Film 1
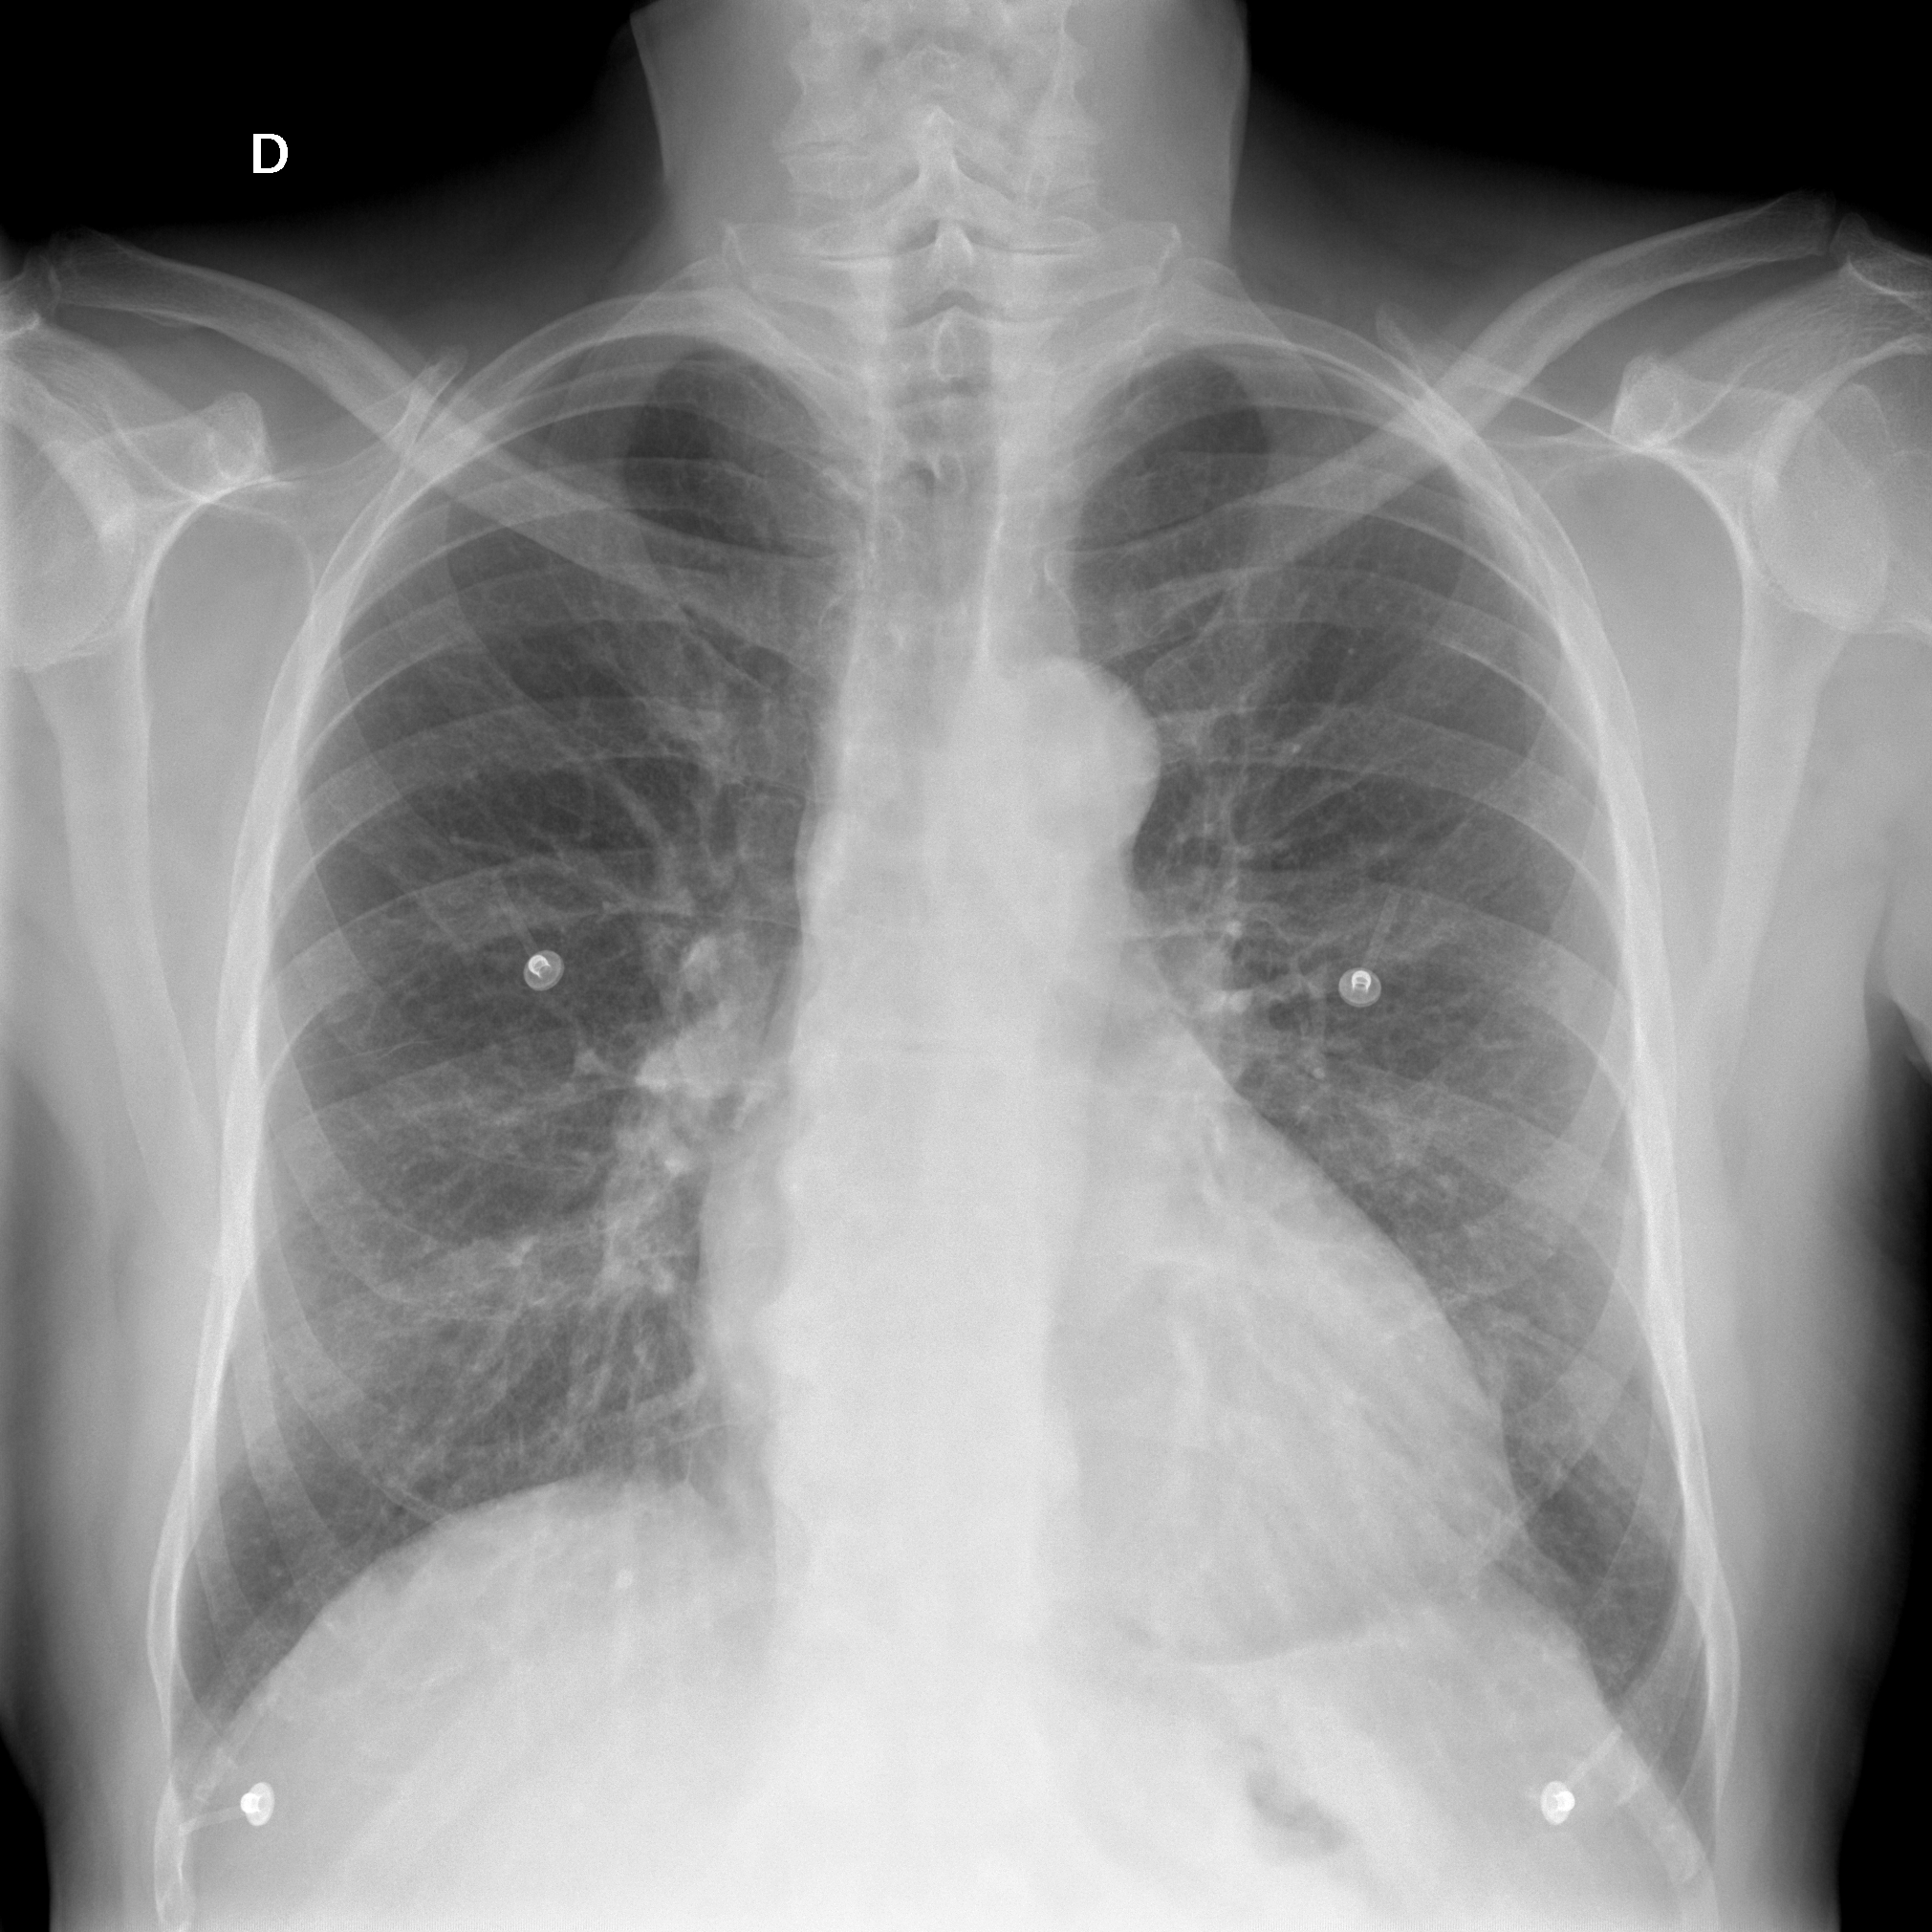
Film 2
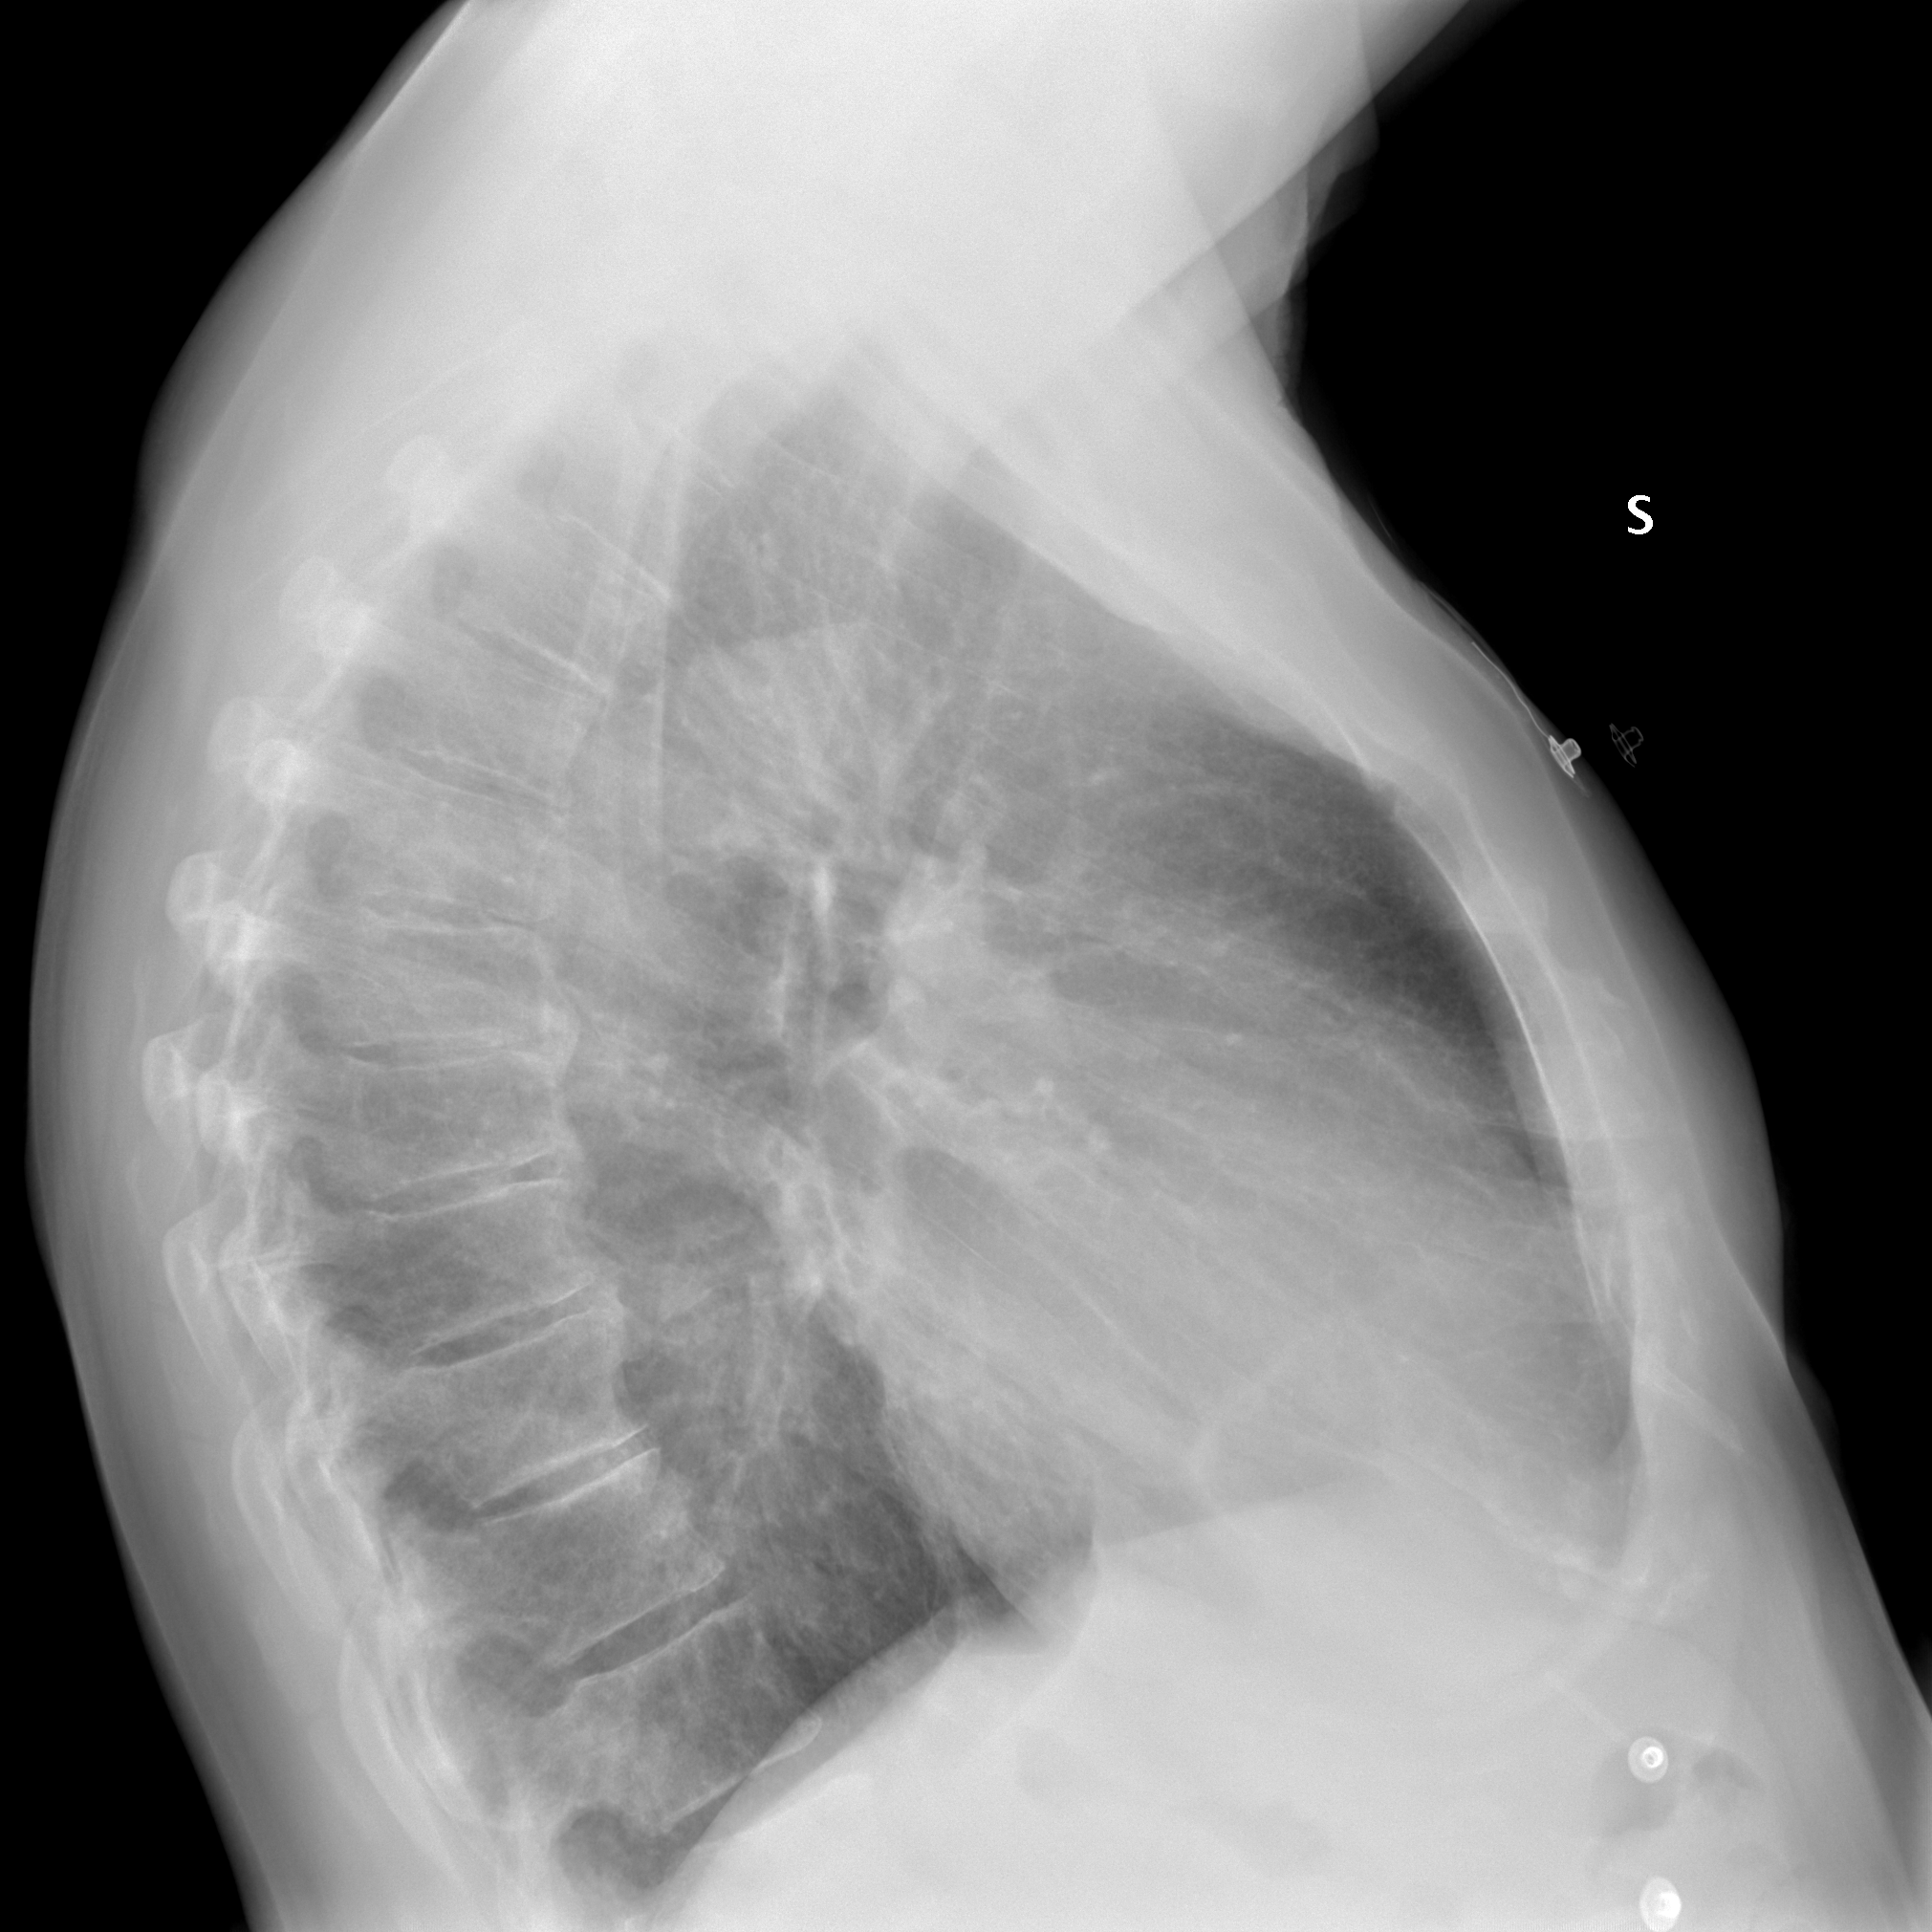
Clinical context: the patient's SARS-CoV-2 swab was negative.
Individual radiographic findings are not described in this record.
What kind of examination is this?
Chest X-ray, two images: PA (Film 1), lateral (Film 2).
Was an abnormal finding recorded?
No. The examination was labelled as showing no apparent lung abnormality.